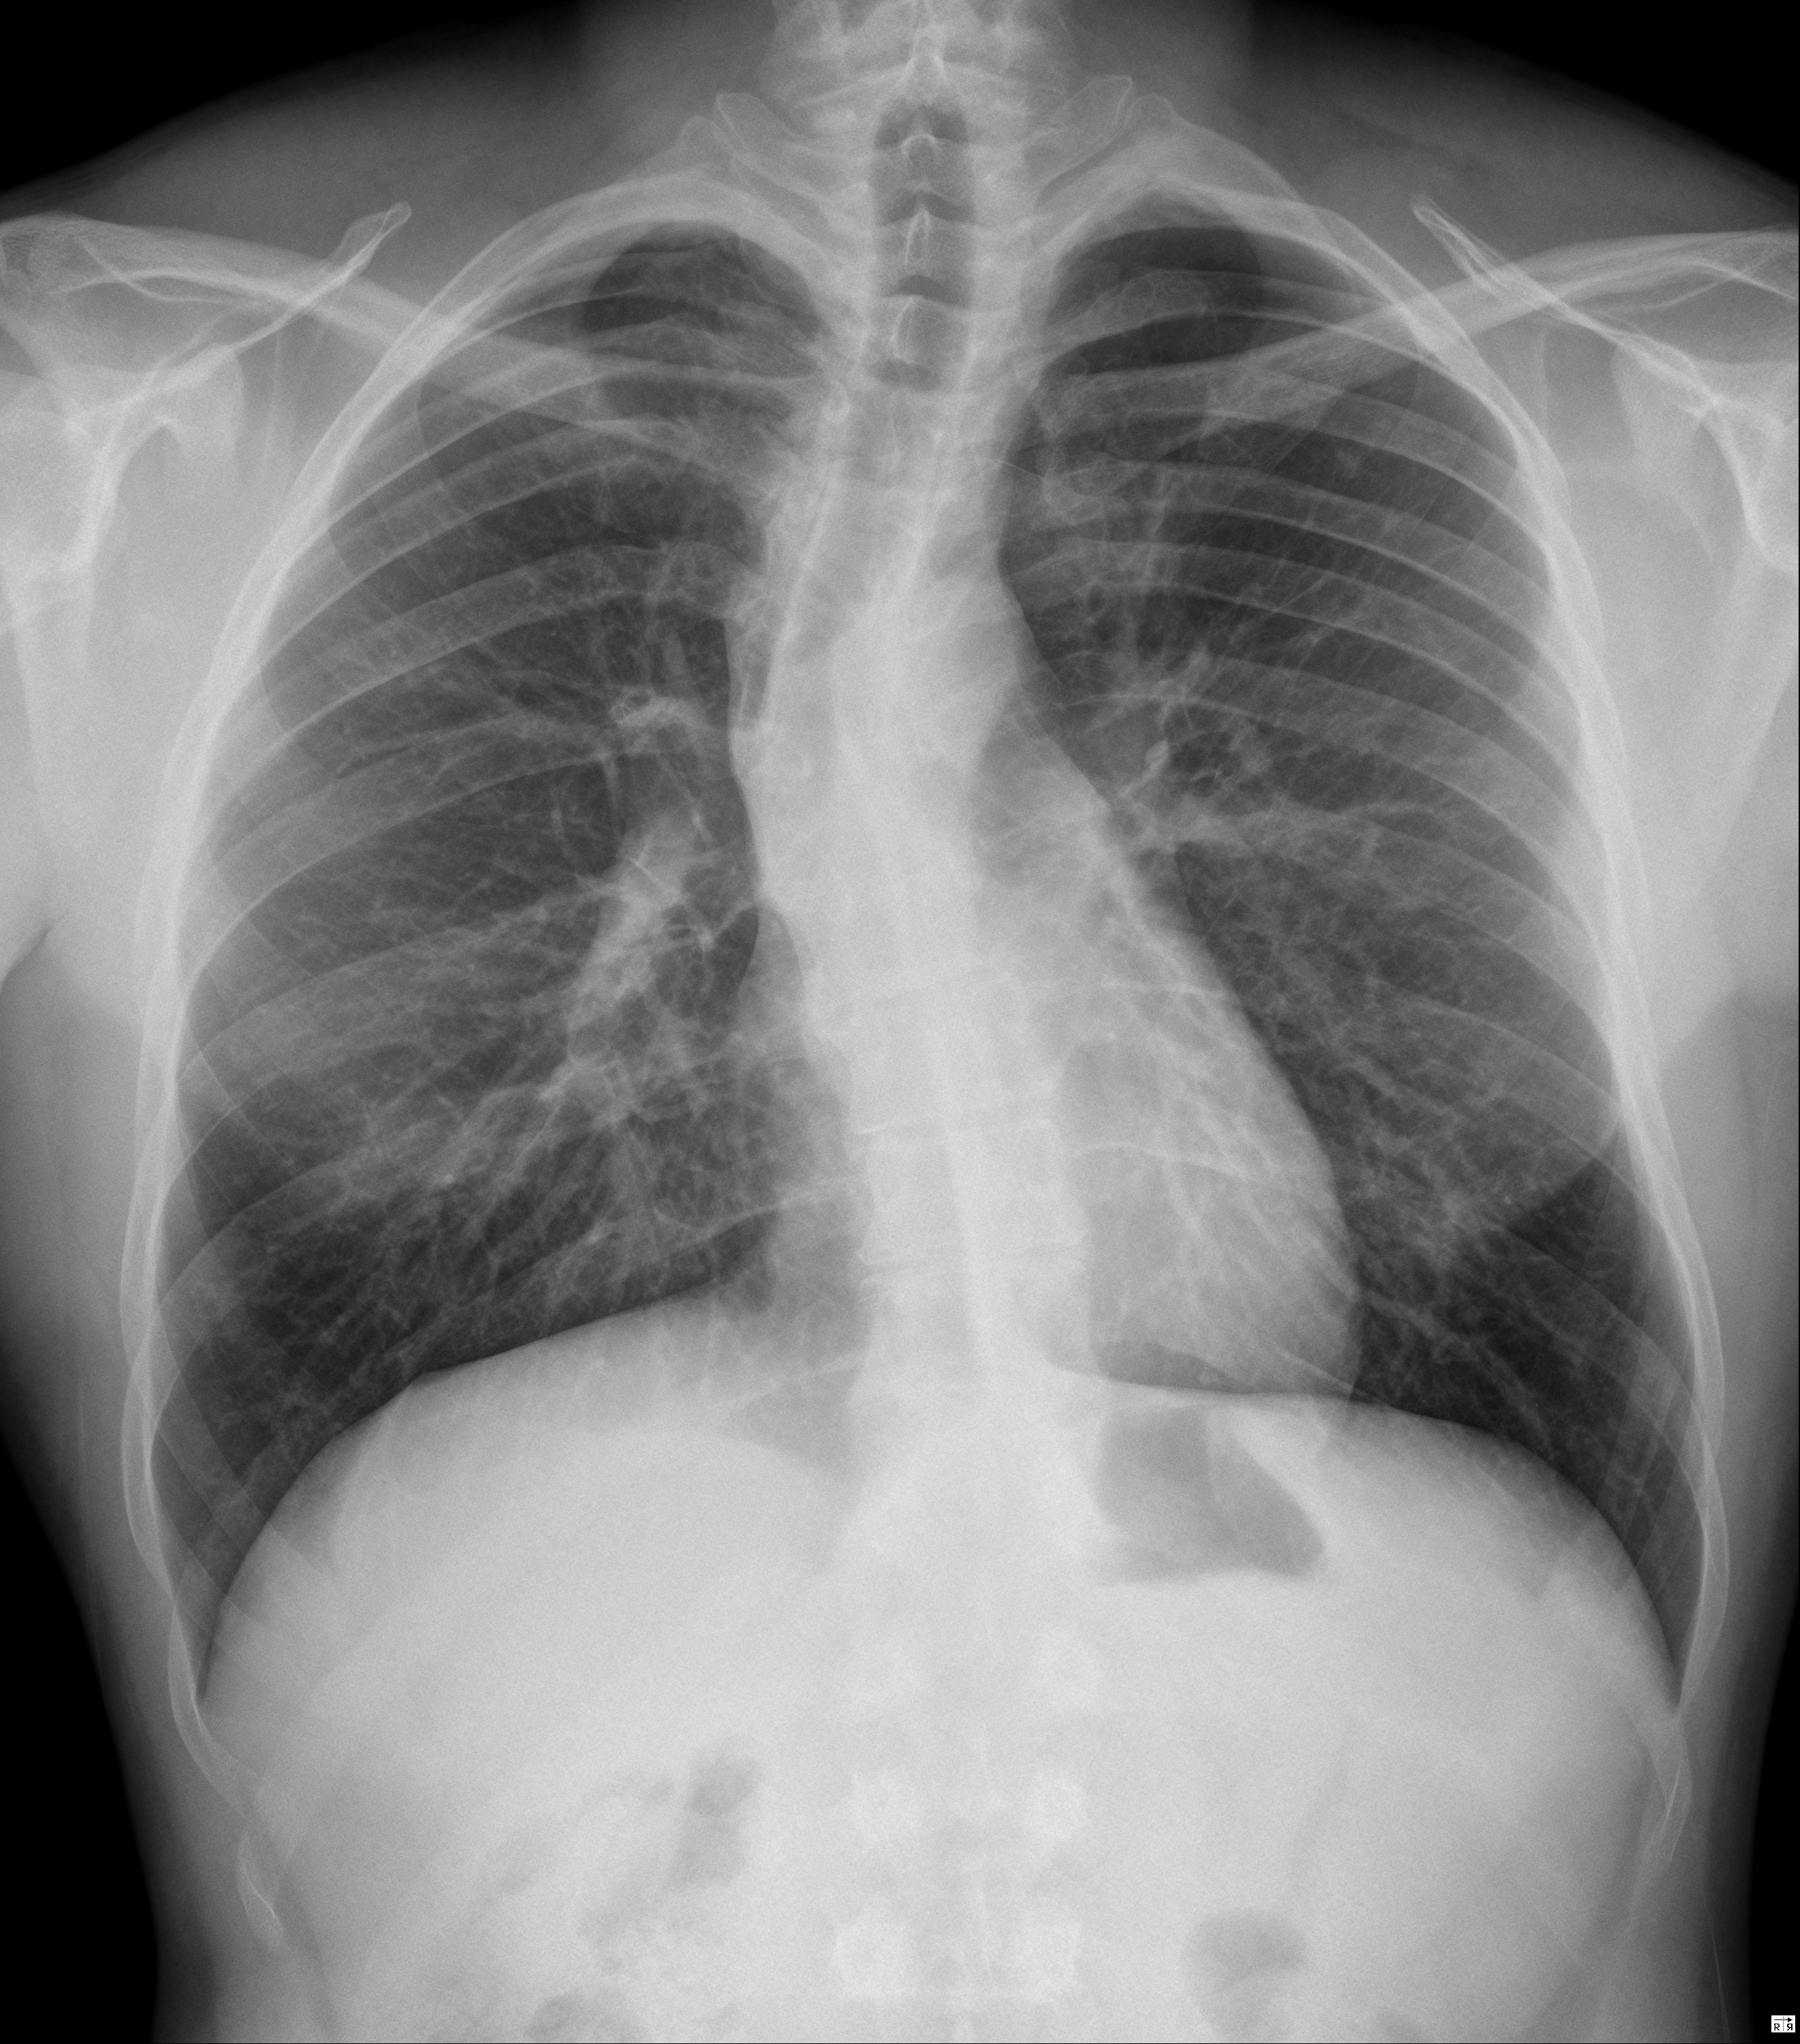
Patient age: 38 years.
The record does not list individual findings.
{"exam": "chest radiograph", "projection": "posteroanterior (PA)", "sex": "male", "covid19_swab": "negative (virus not detected)"}